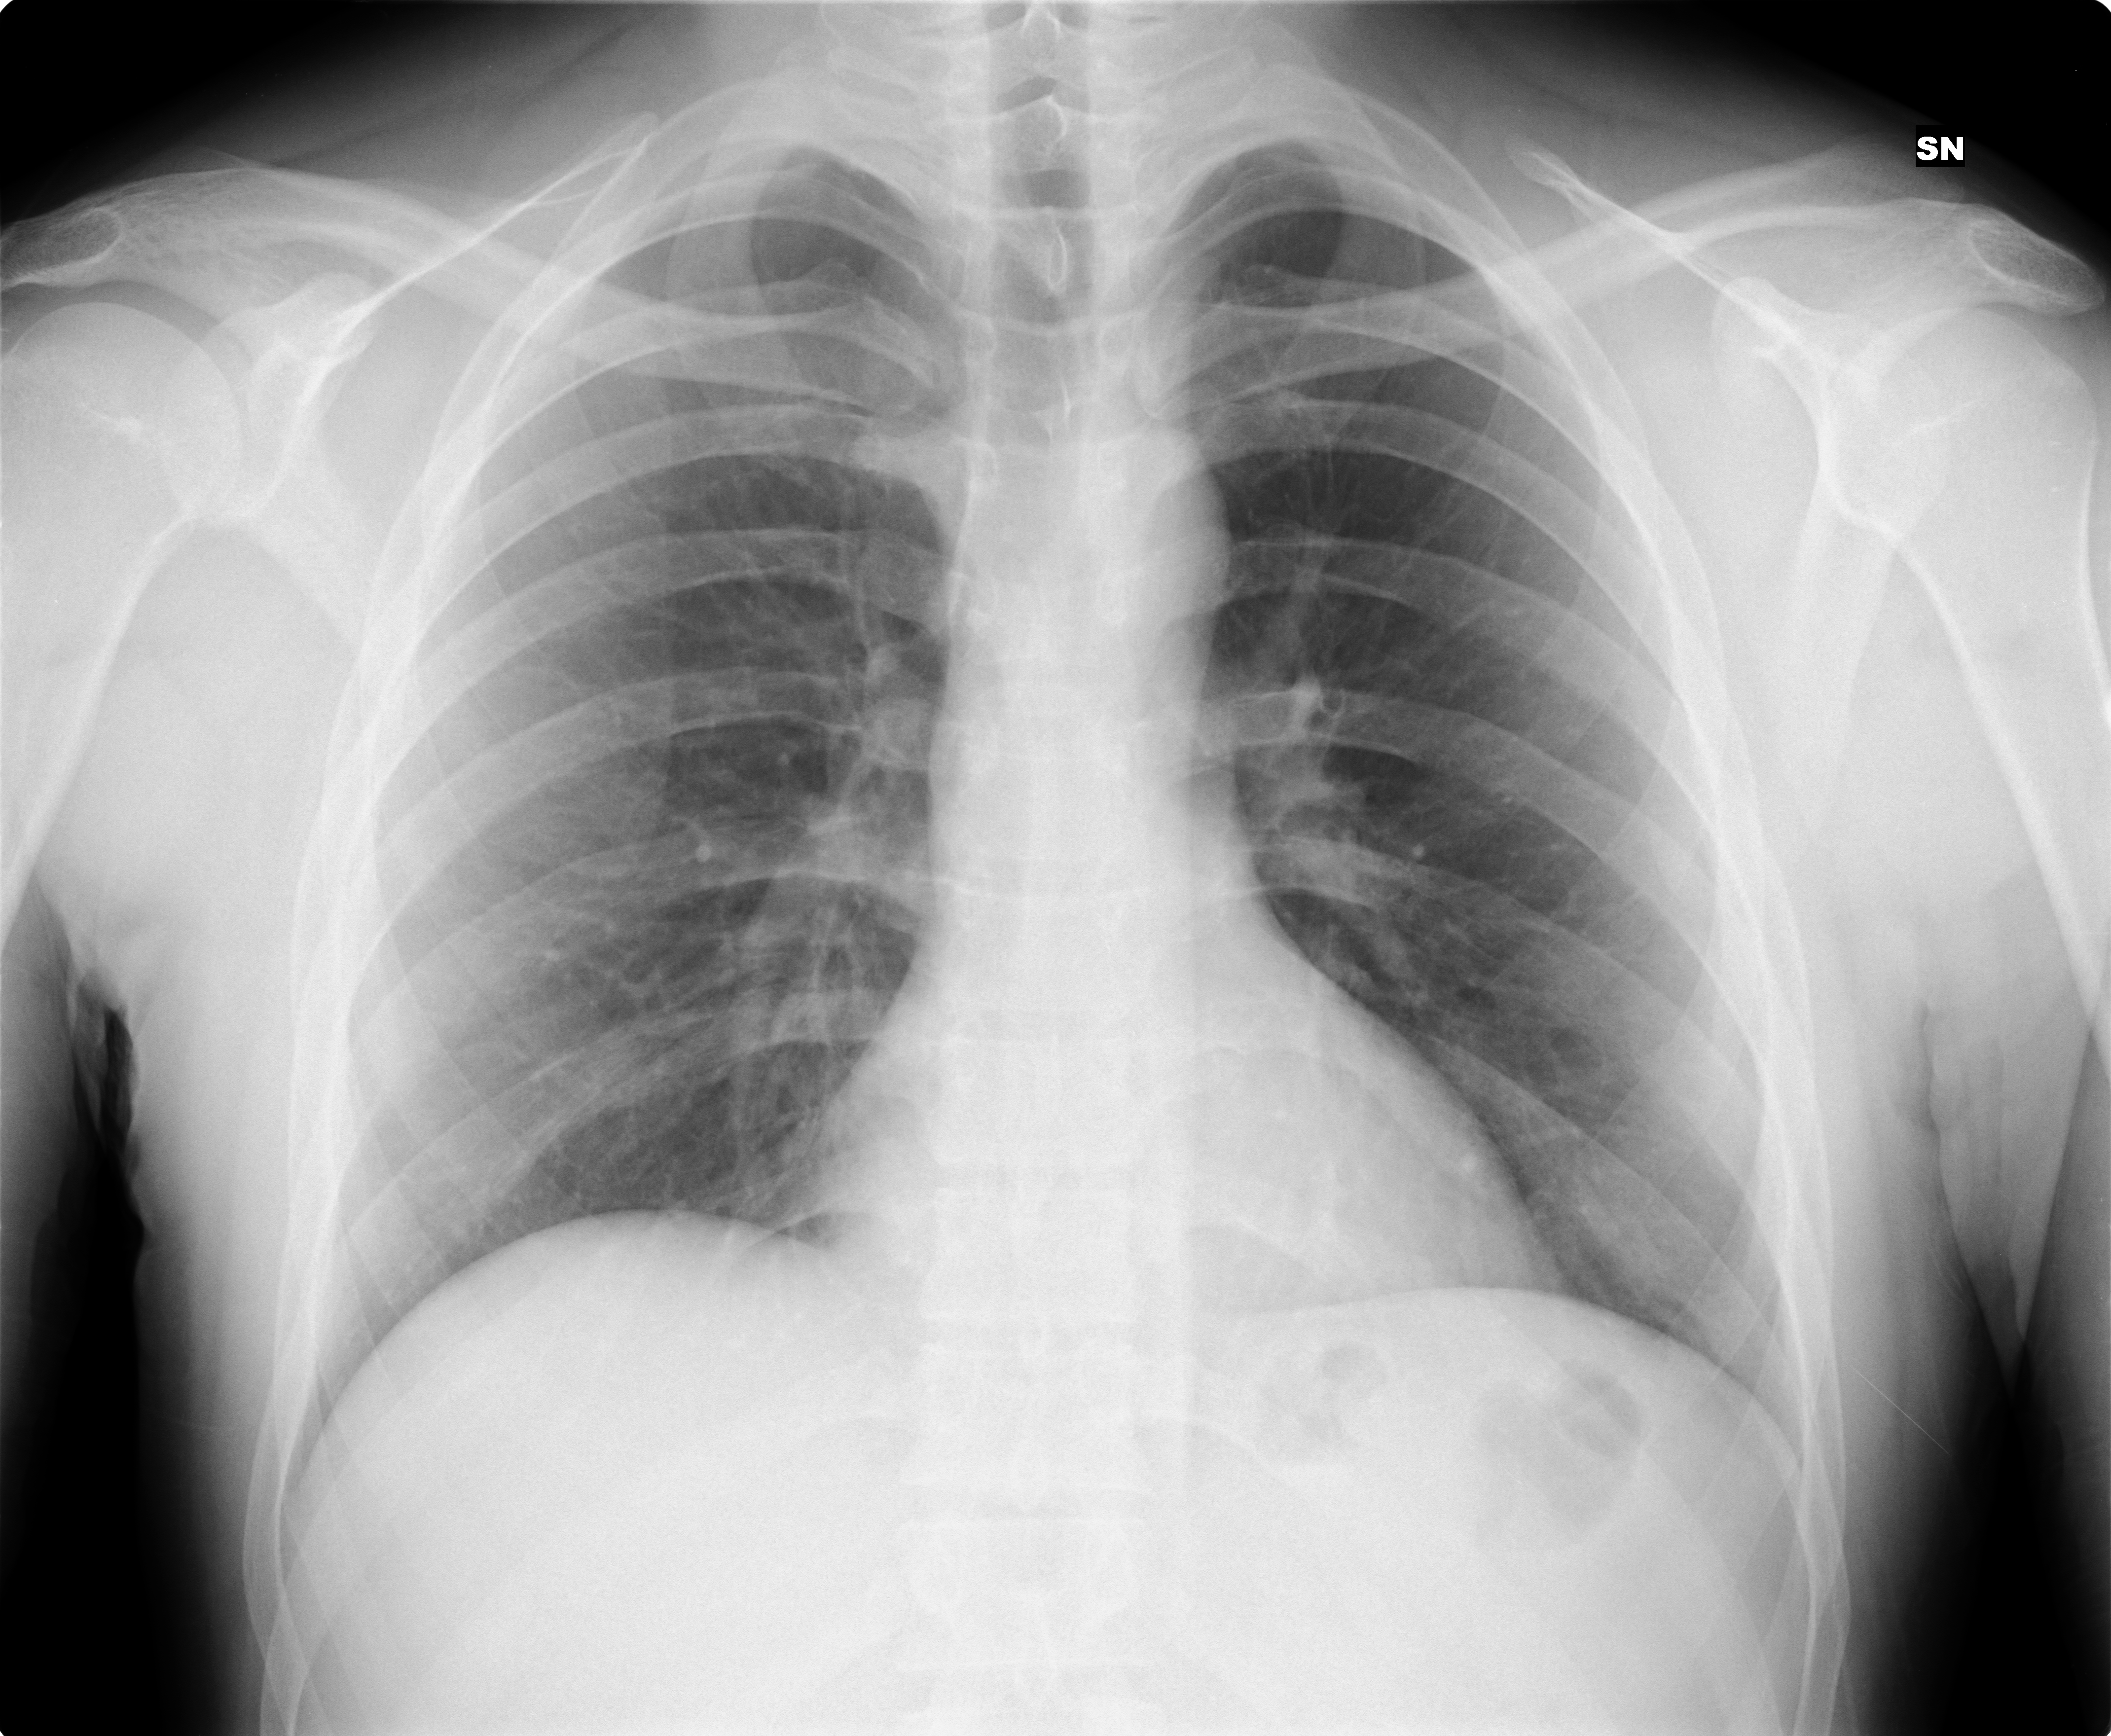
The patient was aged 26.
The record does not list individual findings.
Chest X-ray.
A nasopharyngeal swab did not detect SARS-CoV-2 in this patient.
Review by radiologists found no apparent lung pathology.